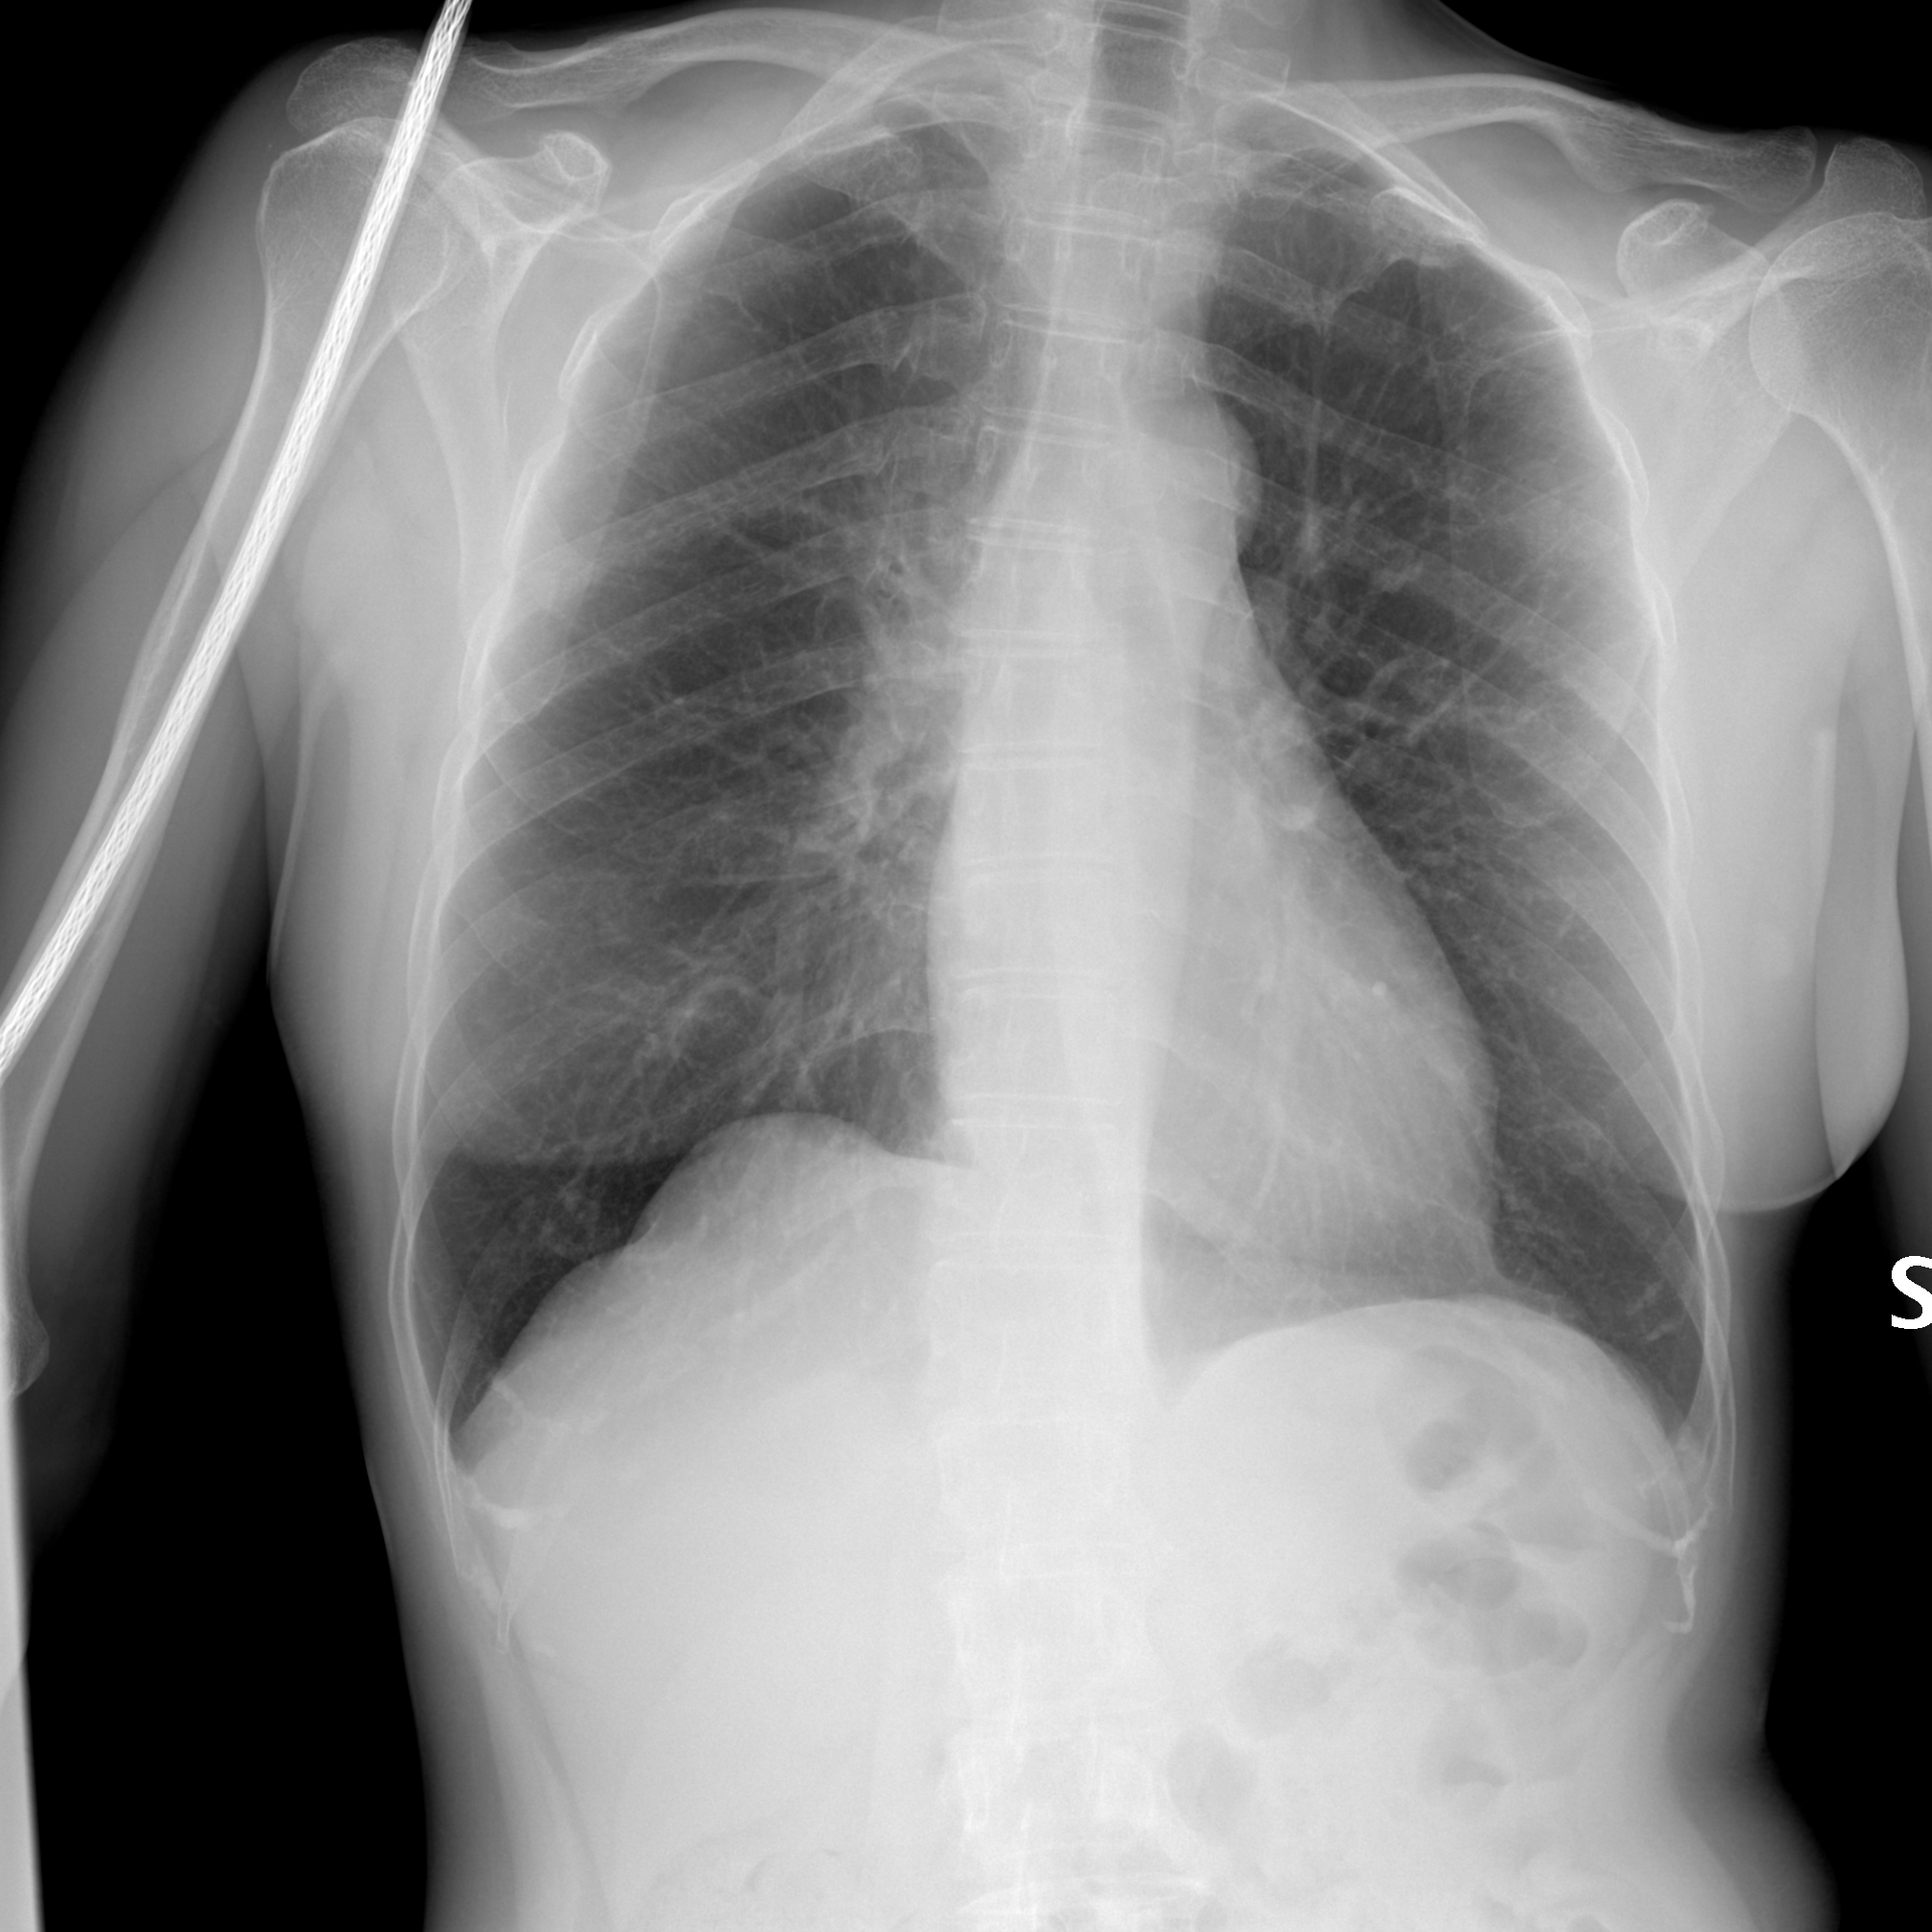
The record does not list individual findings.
{
  "exam": "chest radiograph",
  "covid19_swab": "positive"
}